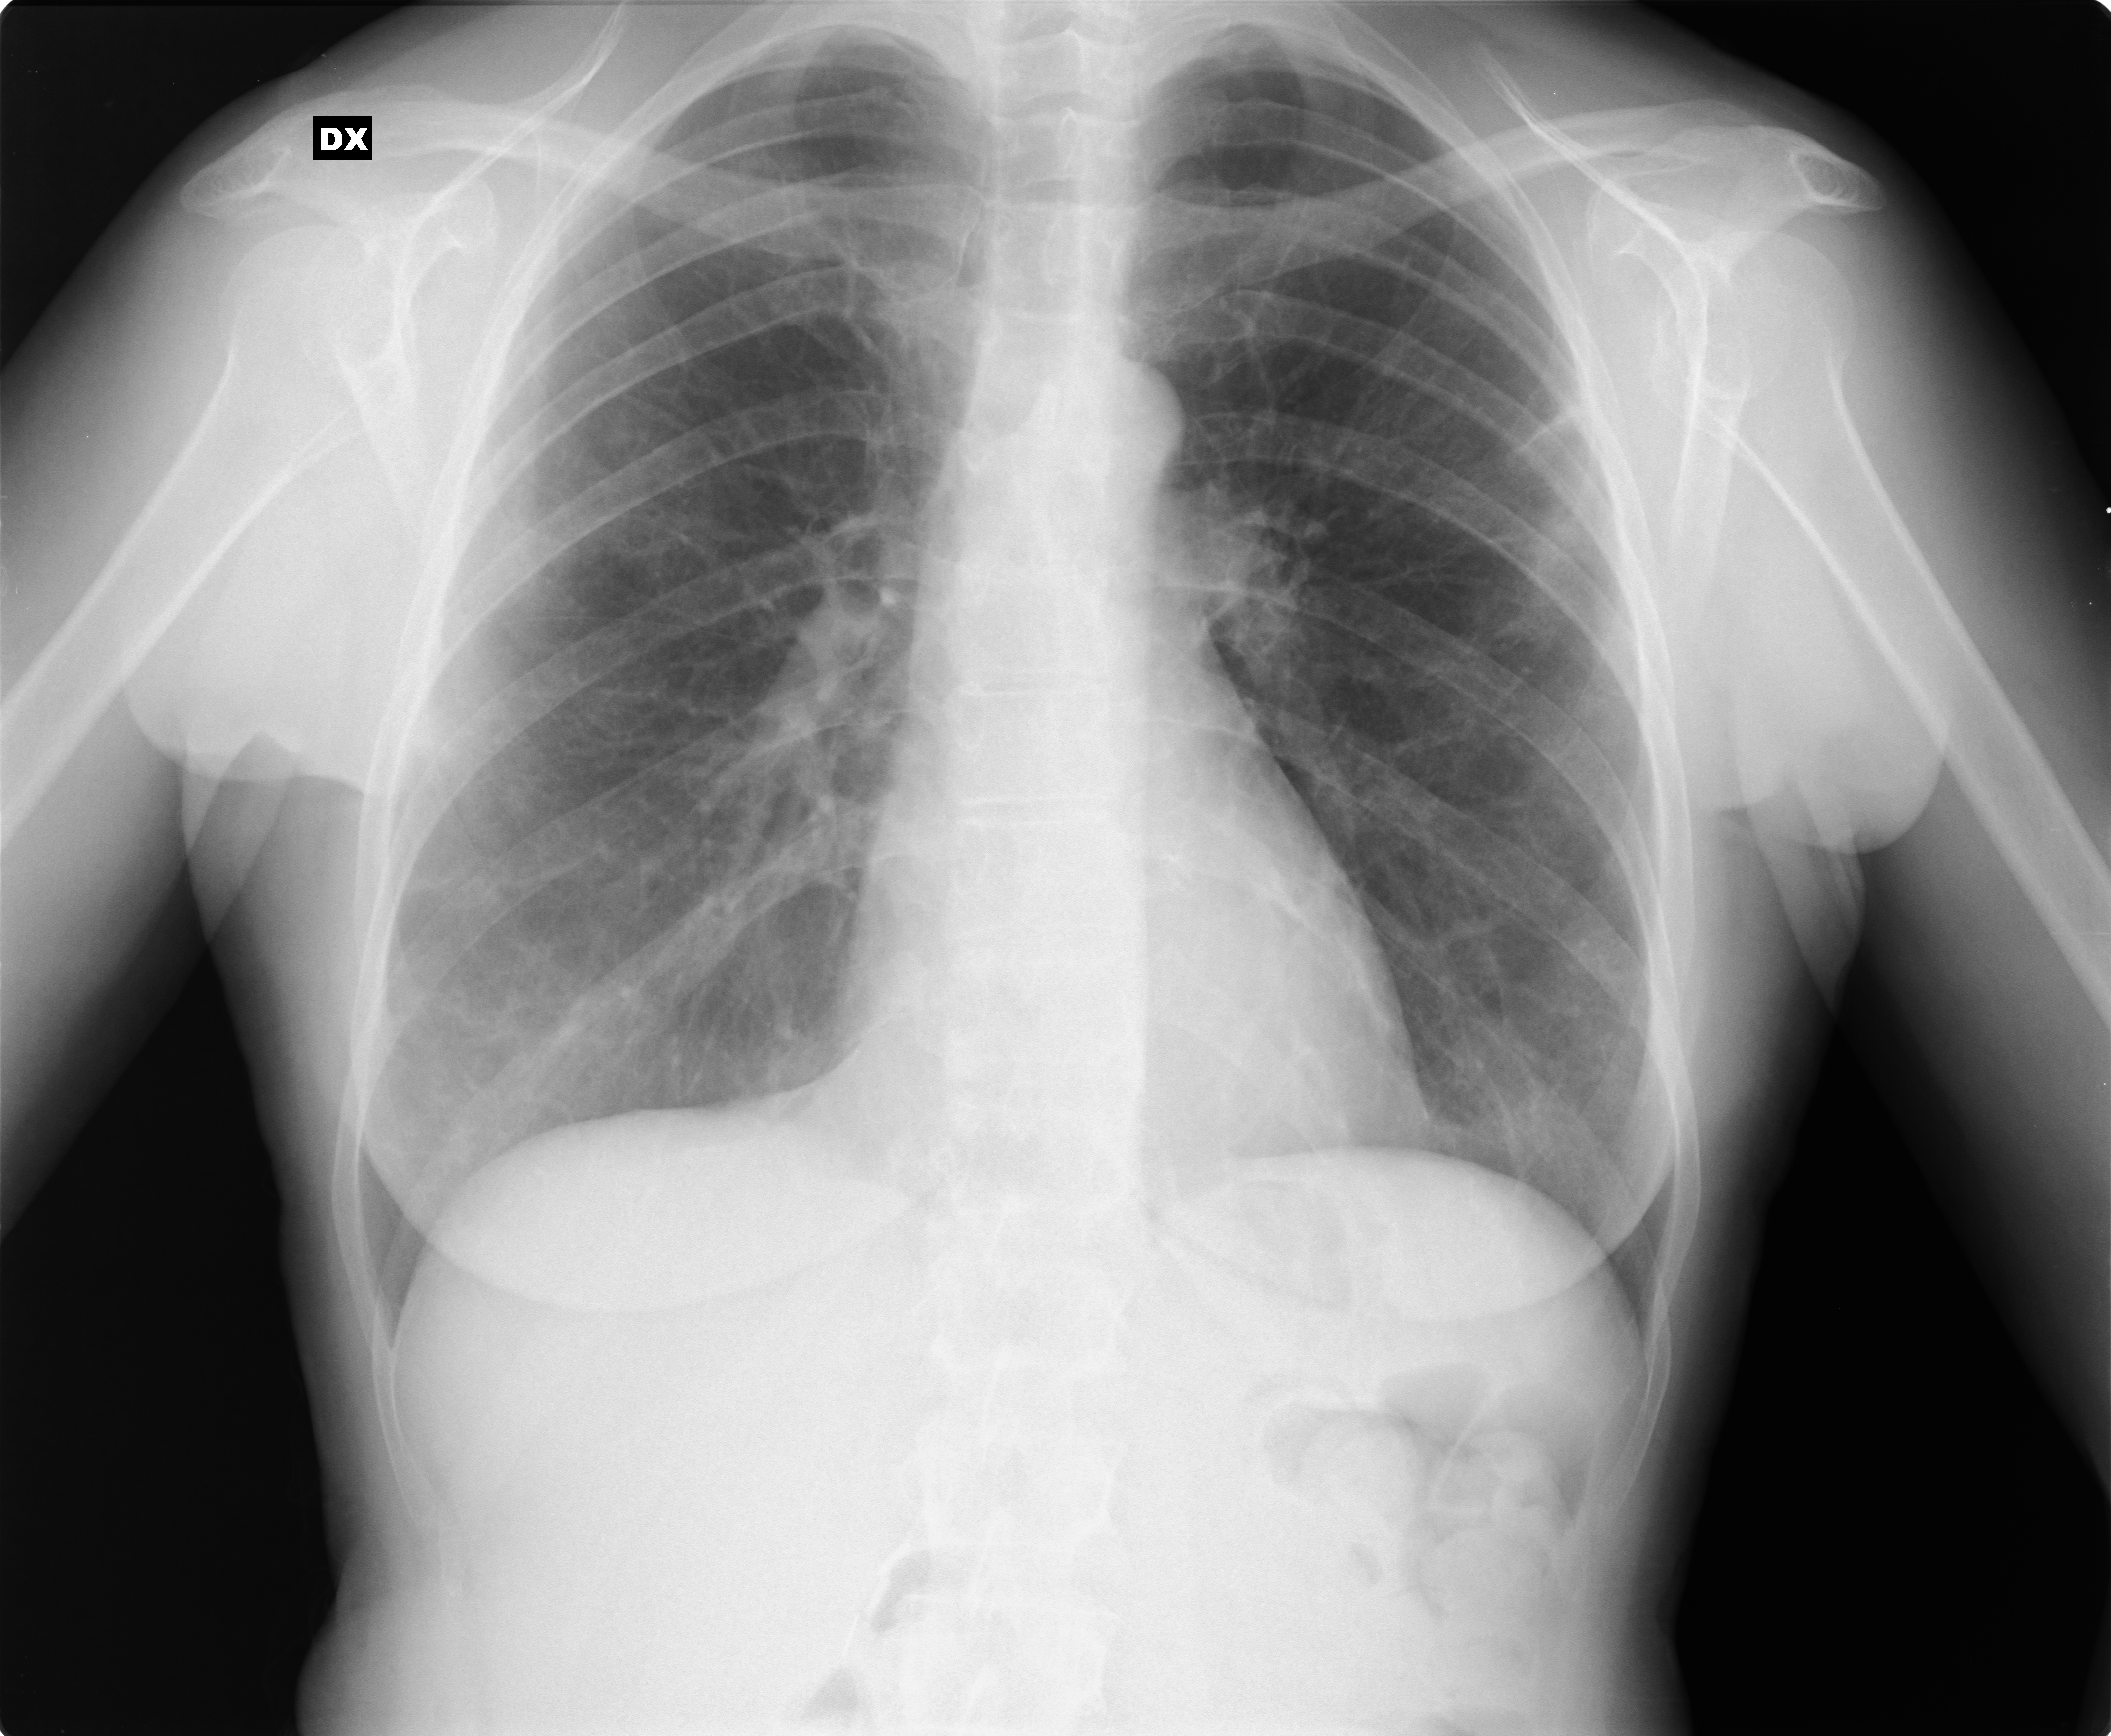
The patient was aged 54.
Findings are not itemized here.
{"study": "chest X-ray", "patient_sex": "female", "sars_cov_2_swab": "positive (virus detected)", "radiologist_label": "radiological finding recorded"}